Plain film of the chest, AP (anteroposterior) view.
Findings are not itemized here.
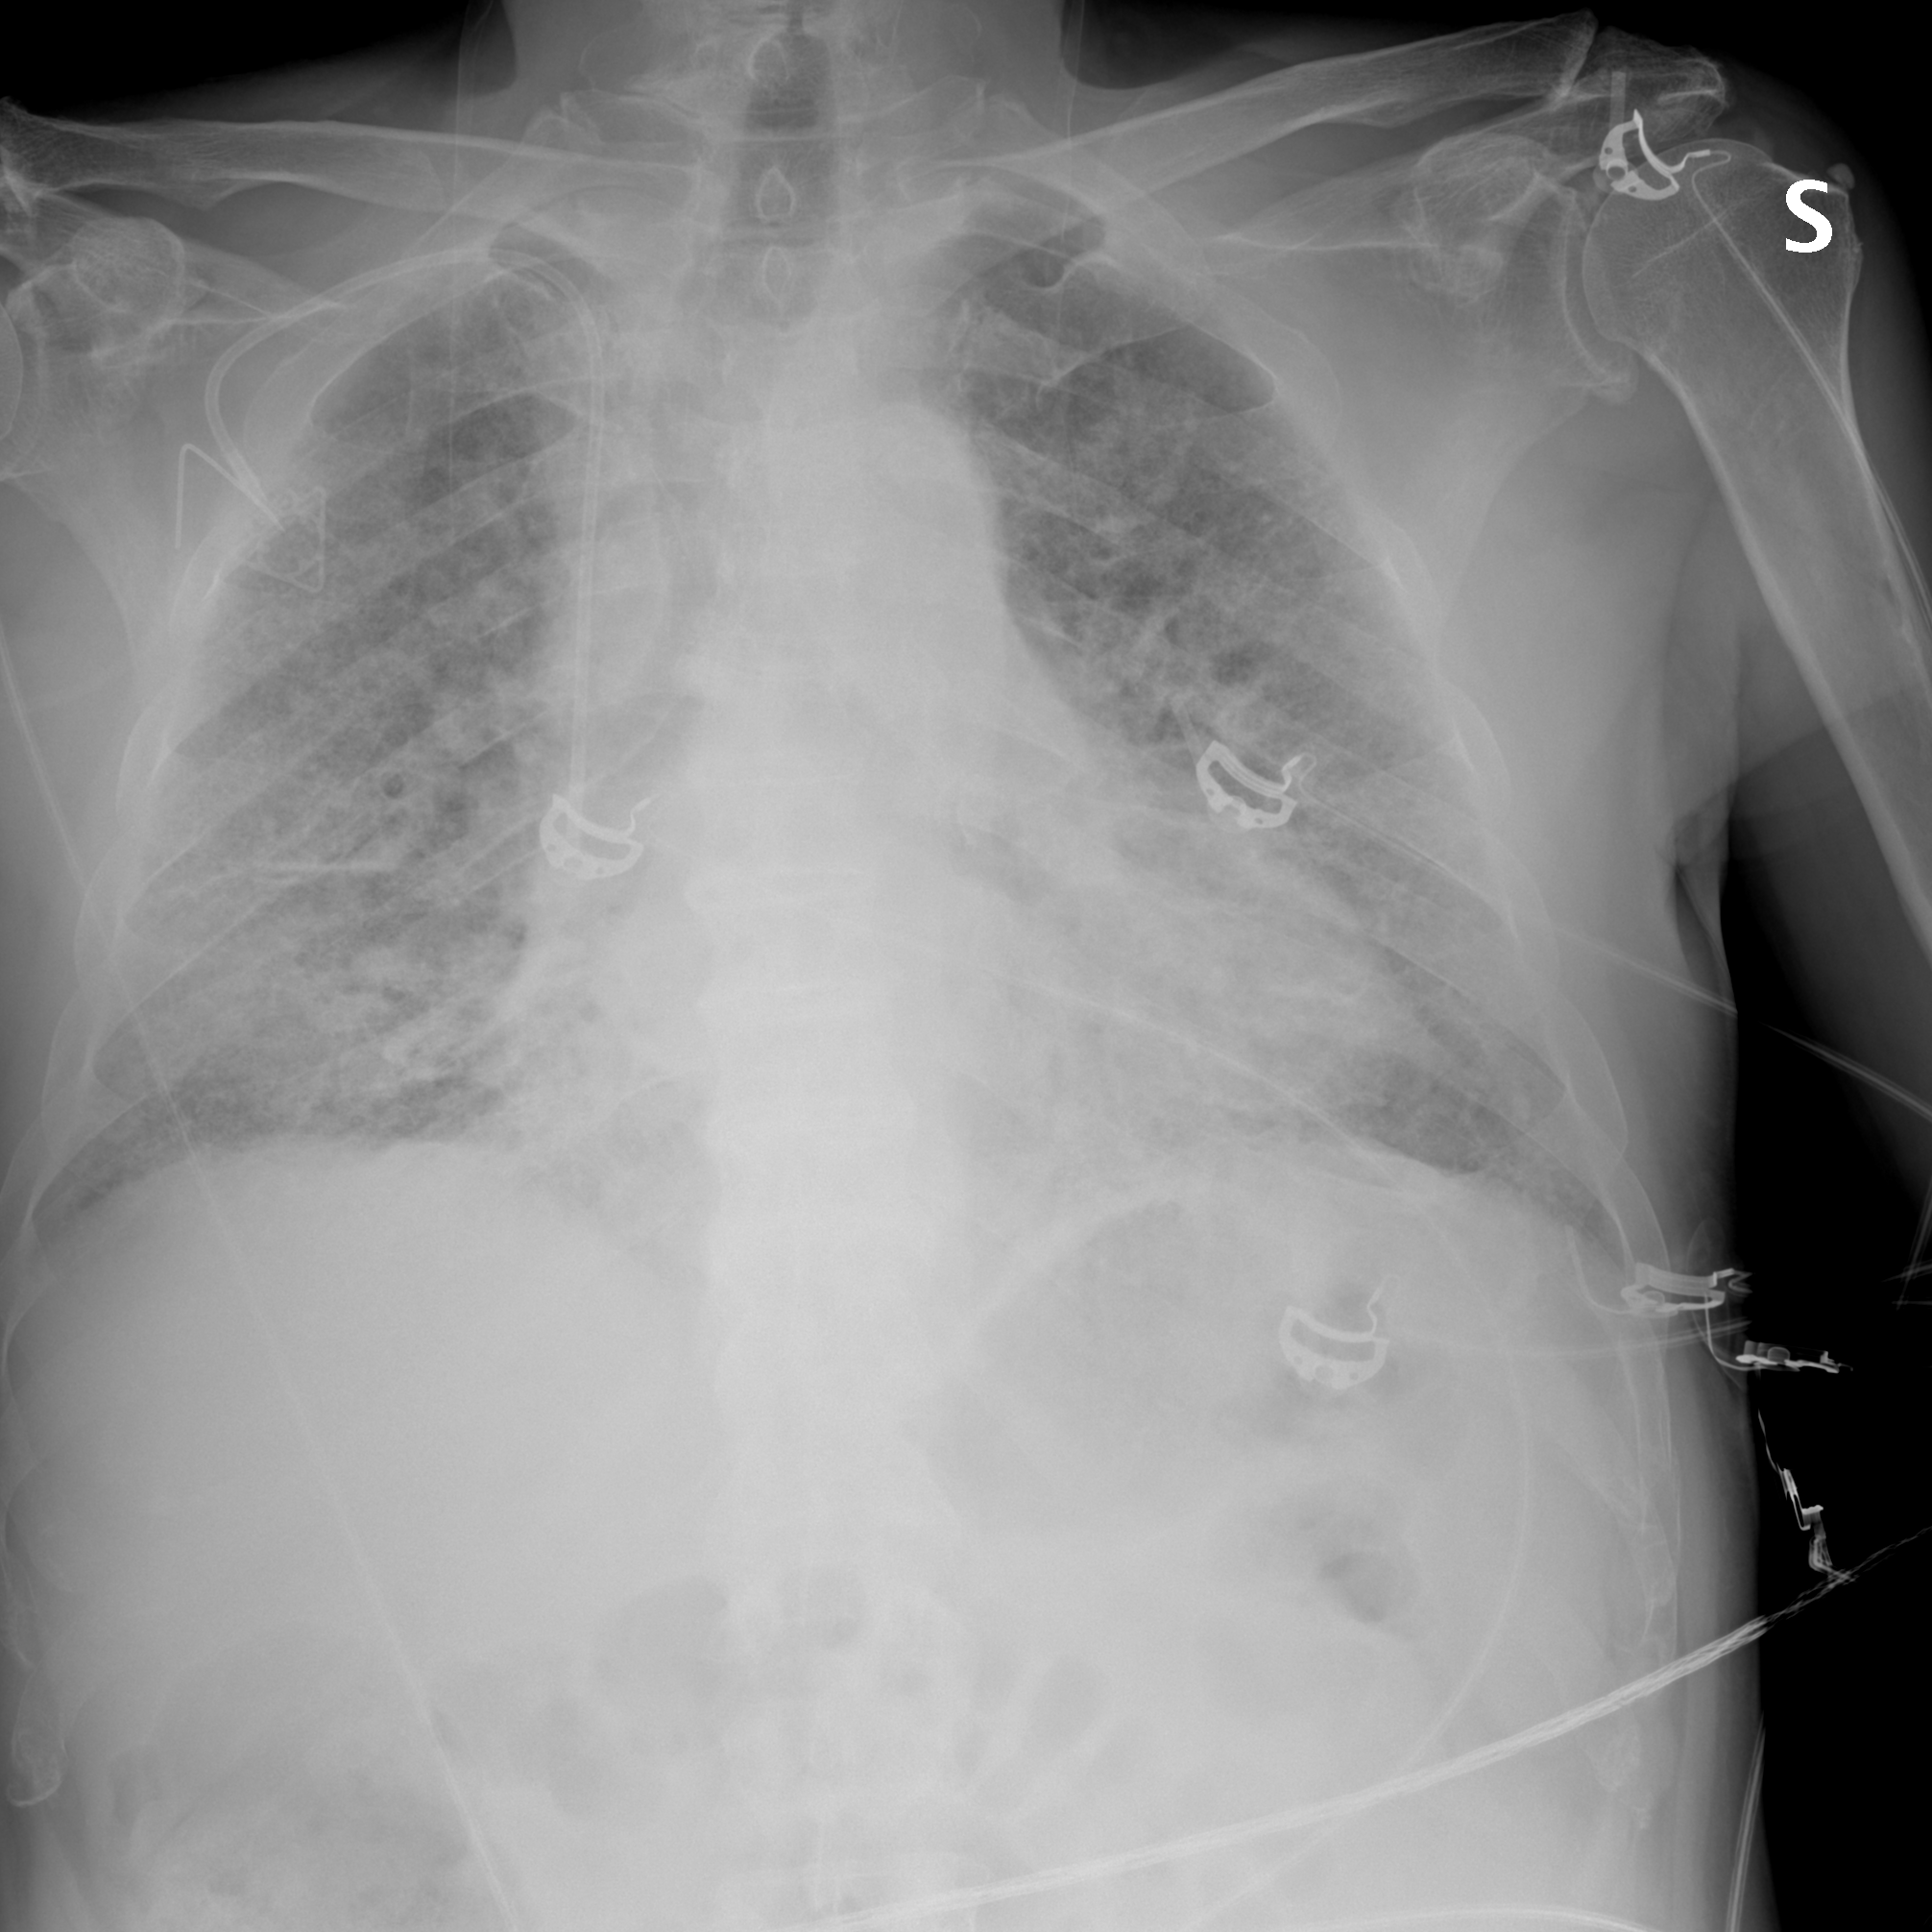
The patient tested positive for COVID-19 on a nasopharyngeal swab.